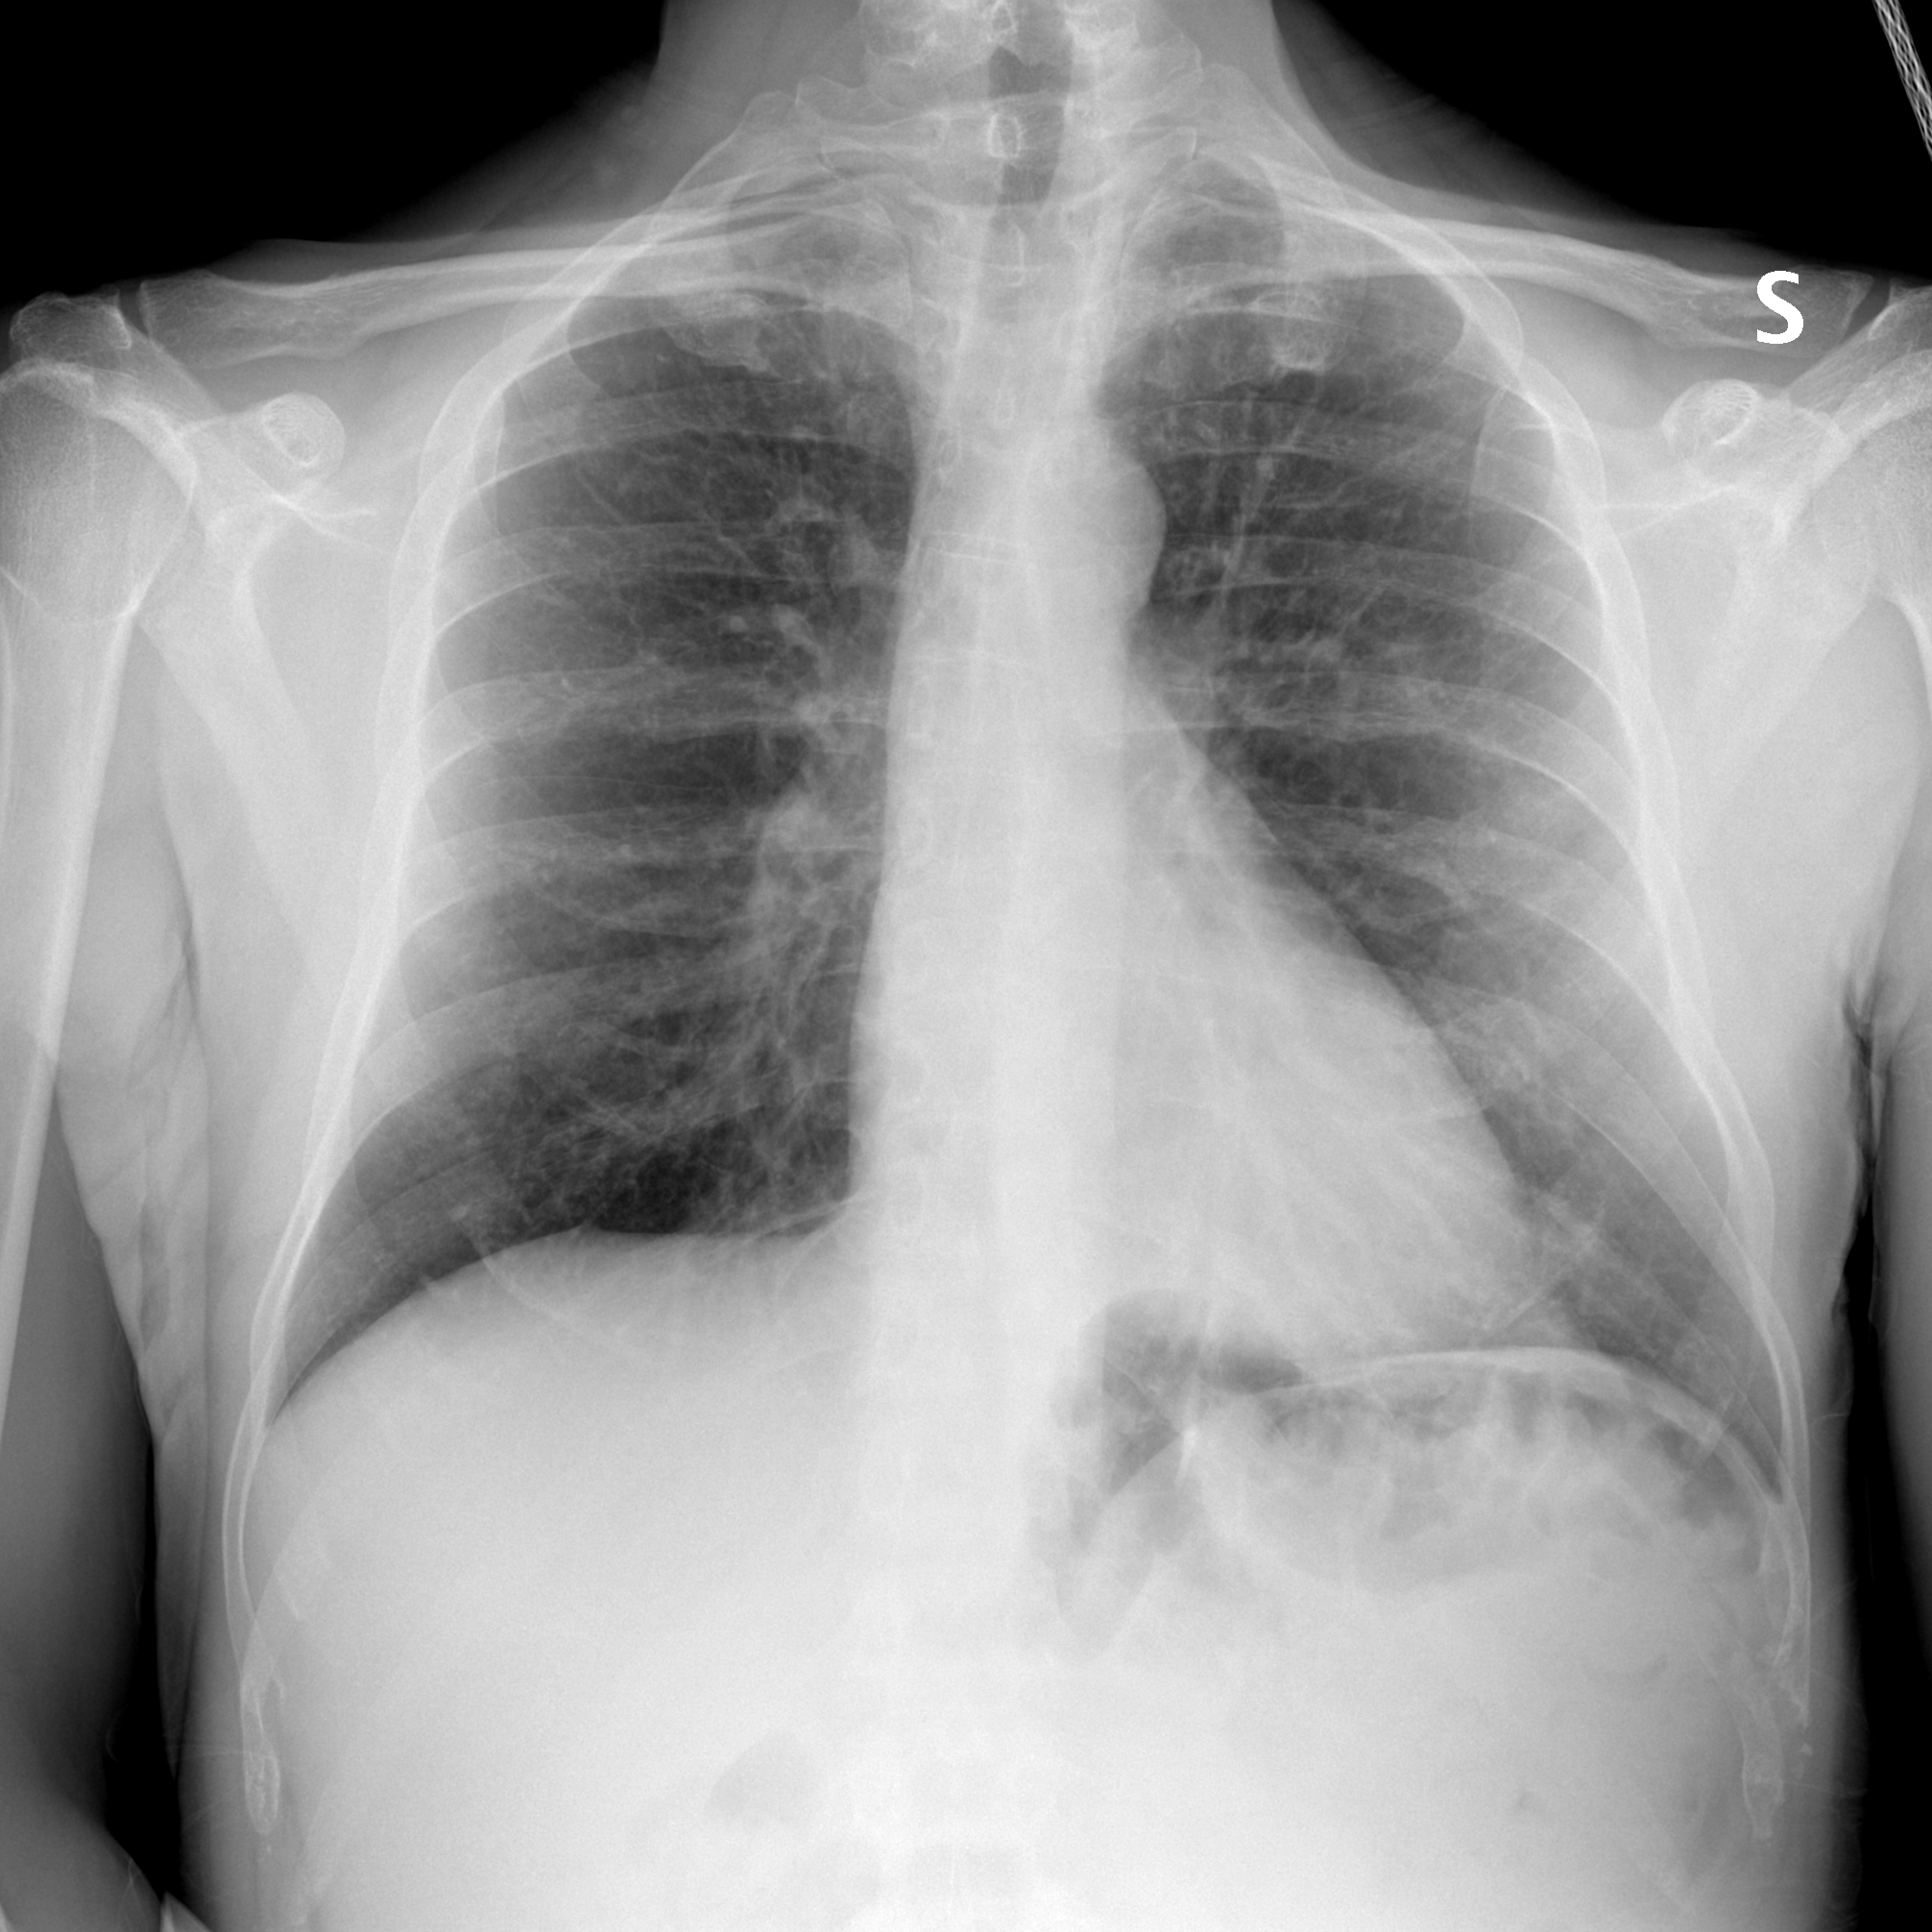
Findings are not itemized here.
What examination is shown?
Chest radiograph.
The patient tested positive for COVID-19 on a nasopharyngeal swab.